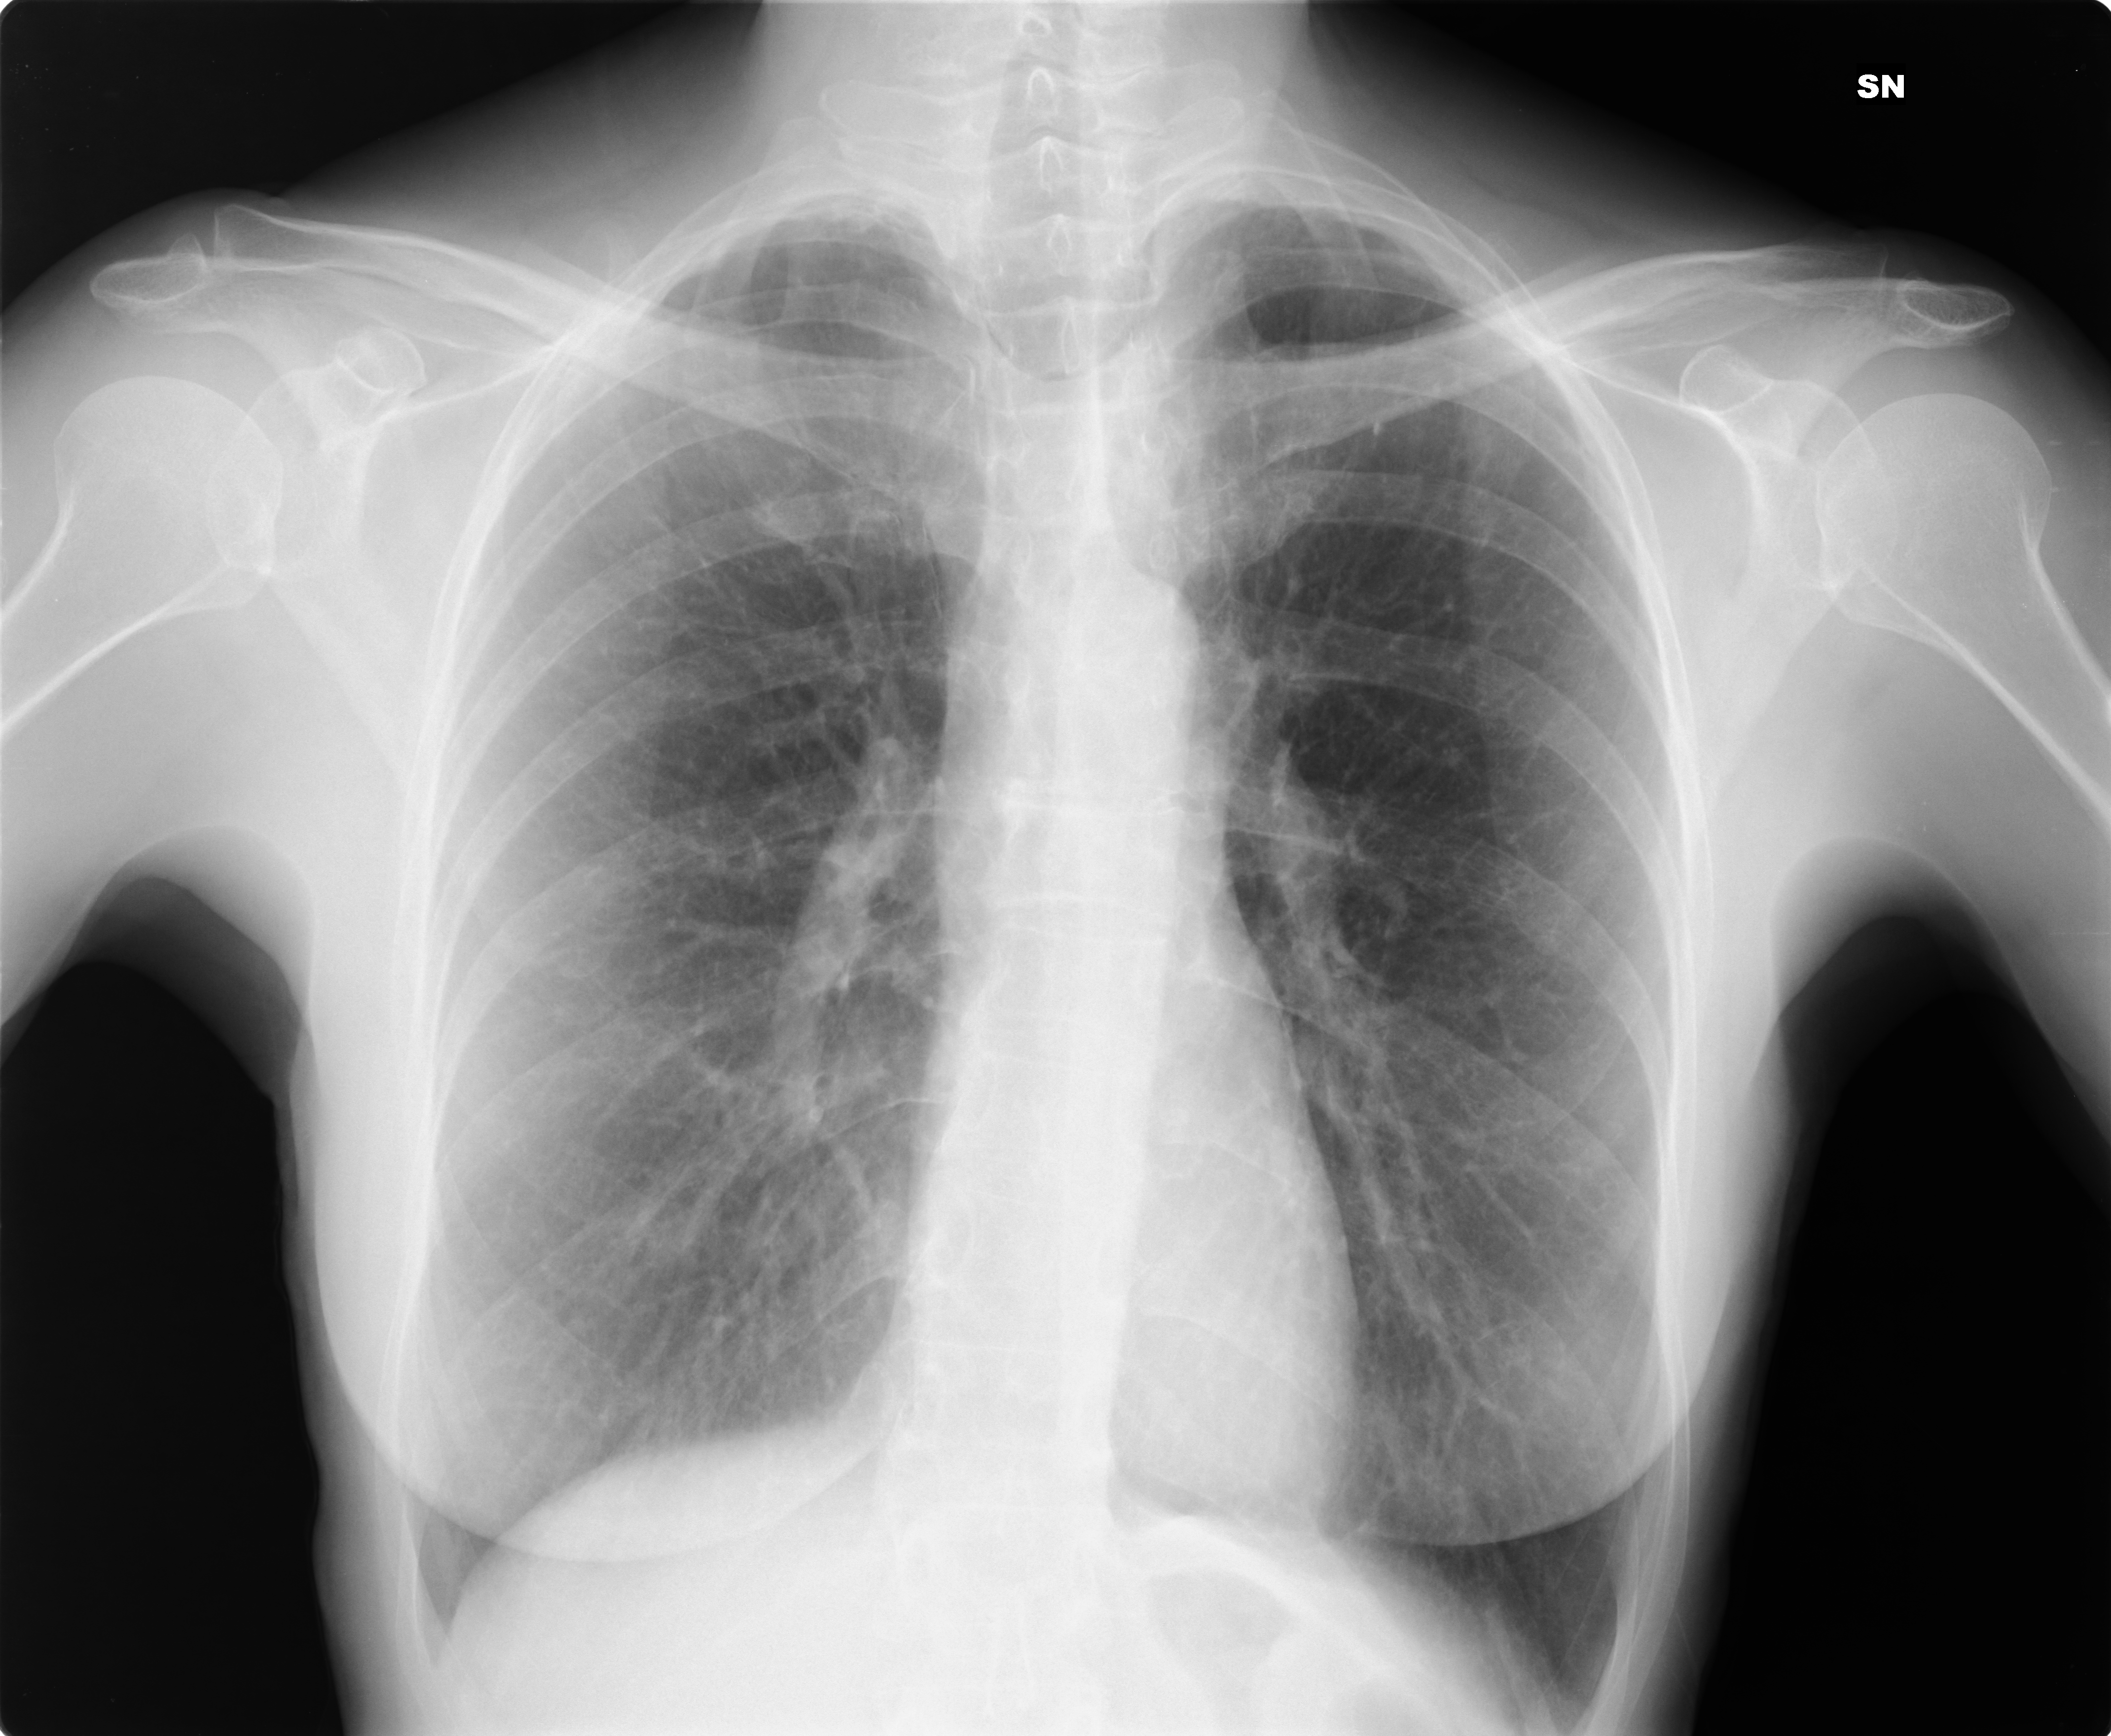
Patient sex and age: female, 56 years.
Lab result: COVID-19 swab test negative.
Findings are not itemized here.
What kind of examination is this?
Chest radiograph.
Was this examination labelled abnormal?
No. Radiologists classed the examination as showing no apparent lung pathology.